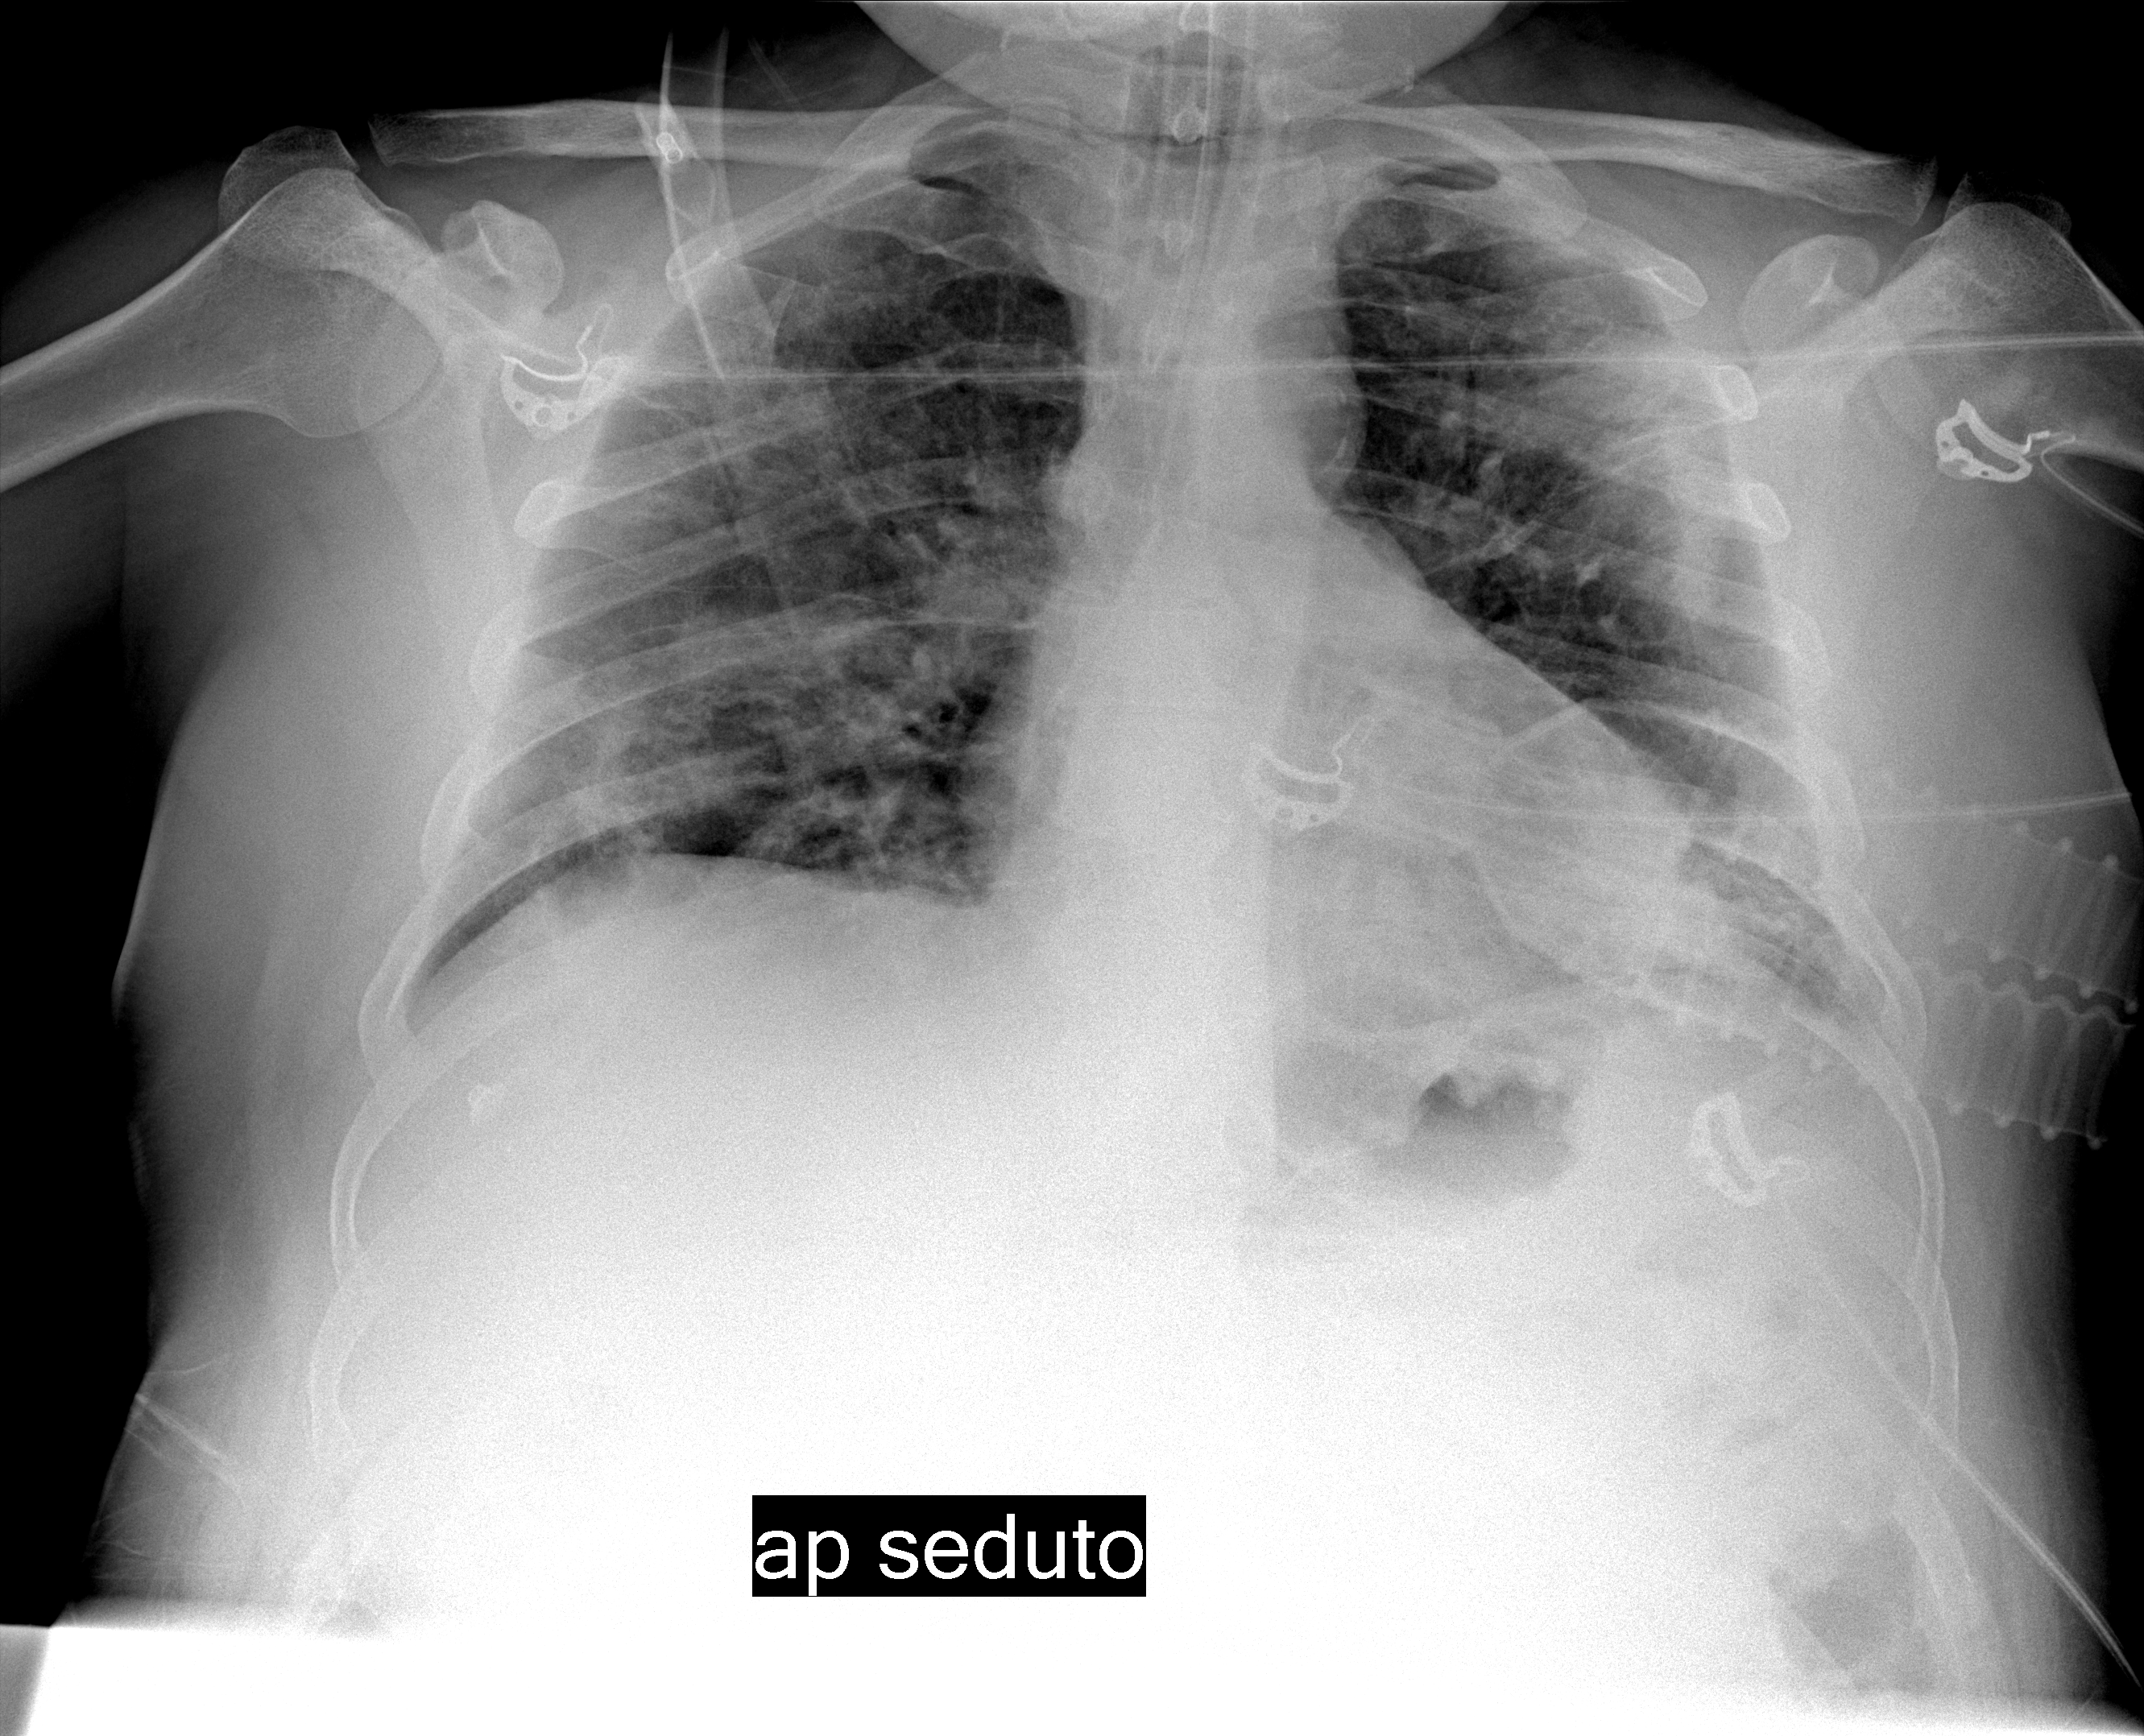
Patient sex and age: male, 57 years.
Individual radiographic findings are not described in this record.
CXR, AP.
SARS-CoV-2 swab:
Positive.
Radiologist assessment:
Abnormal (finding recorded).